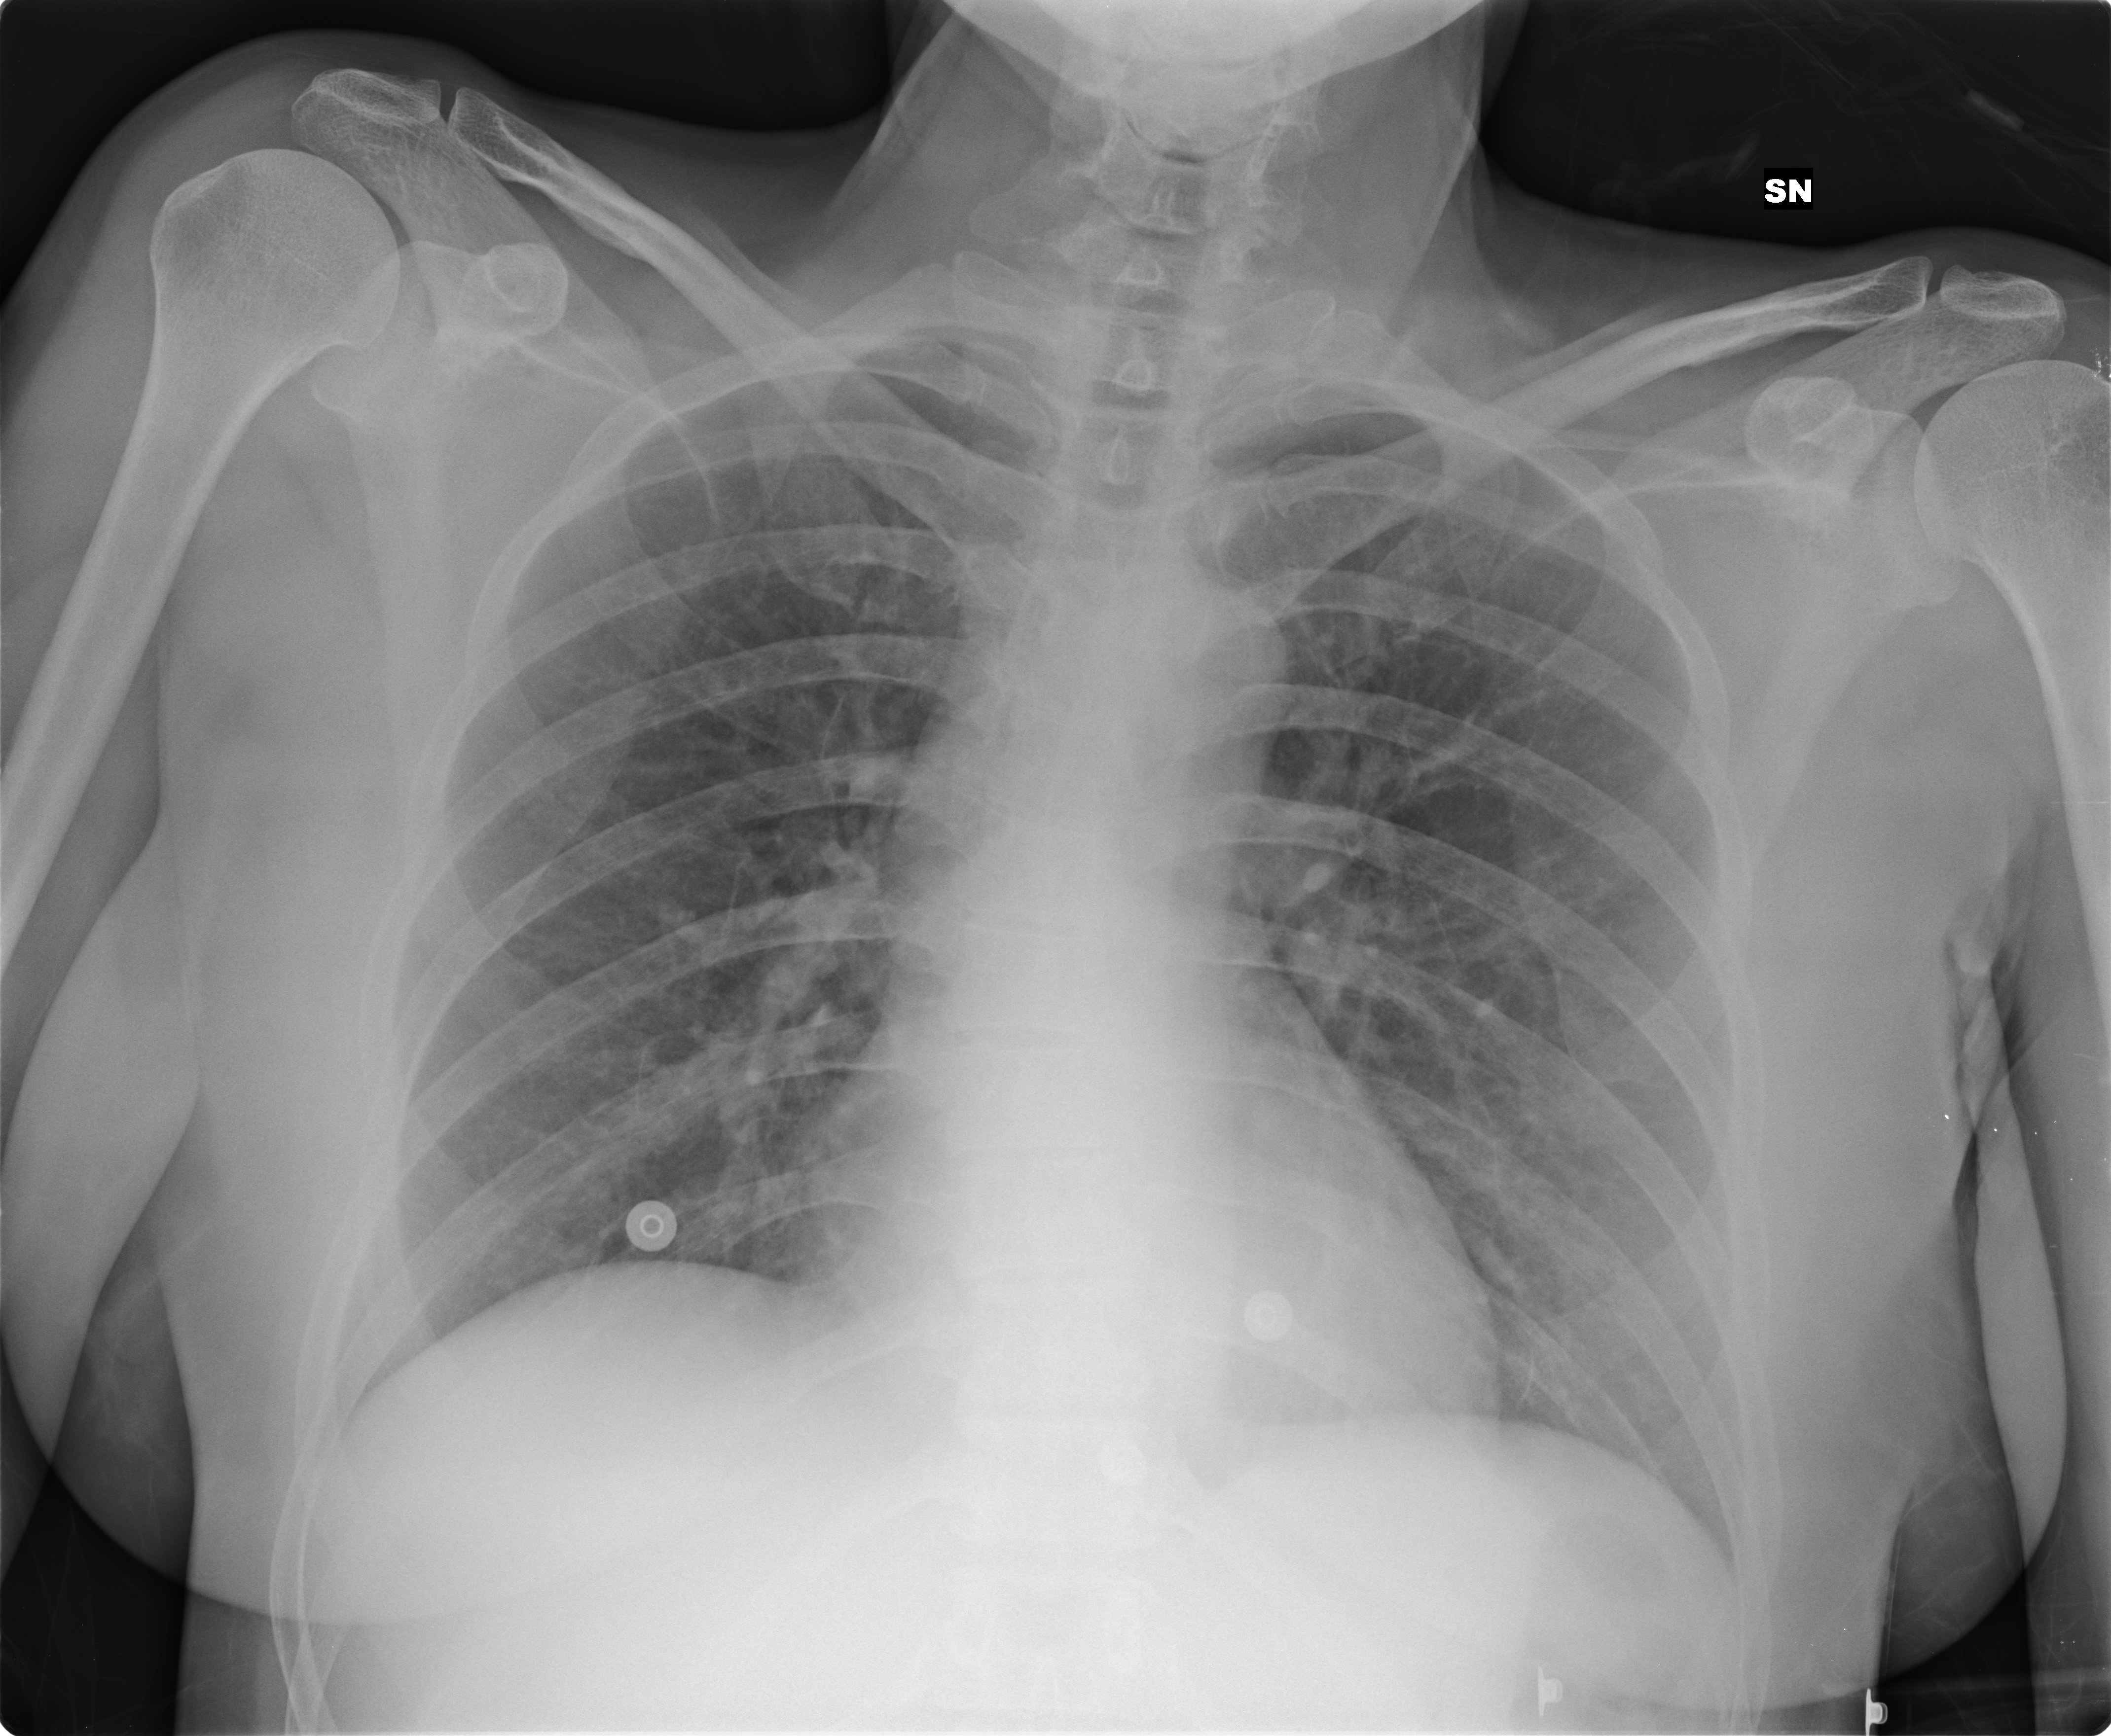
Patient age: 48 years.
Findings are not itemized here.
Study: CXR
Patient sex: female
SARS-CoV-2 swab result: negative (virus not detected)
Radiologists' label: no apparent lung abnormality